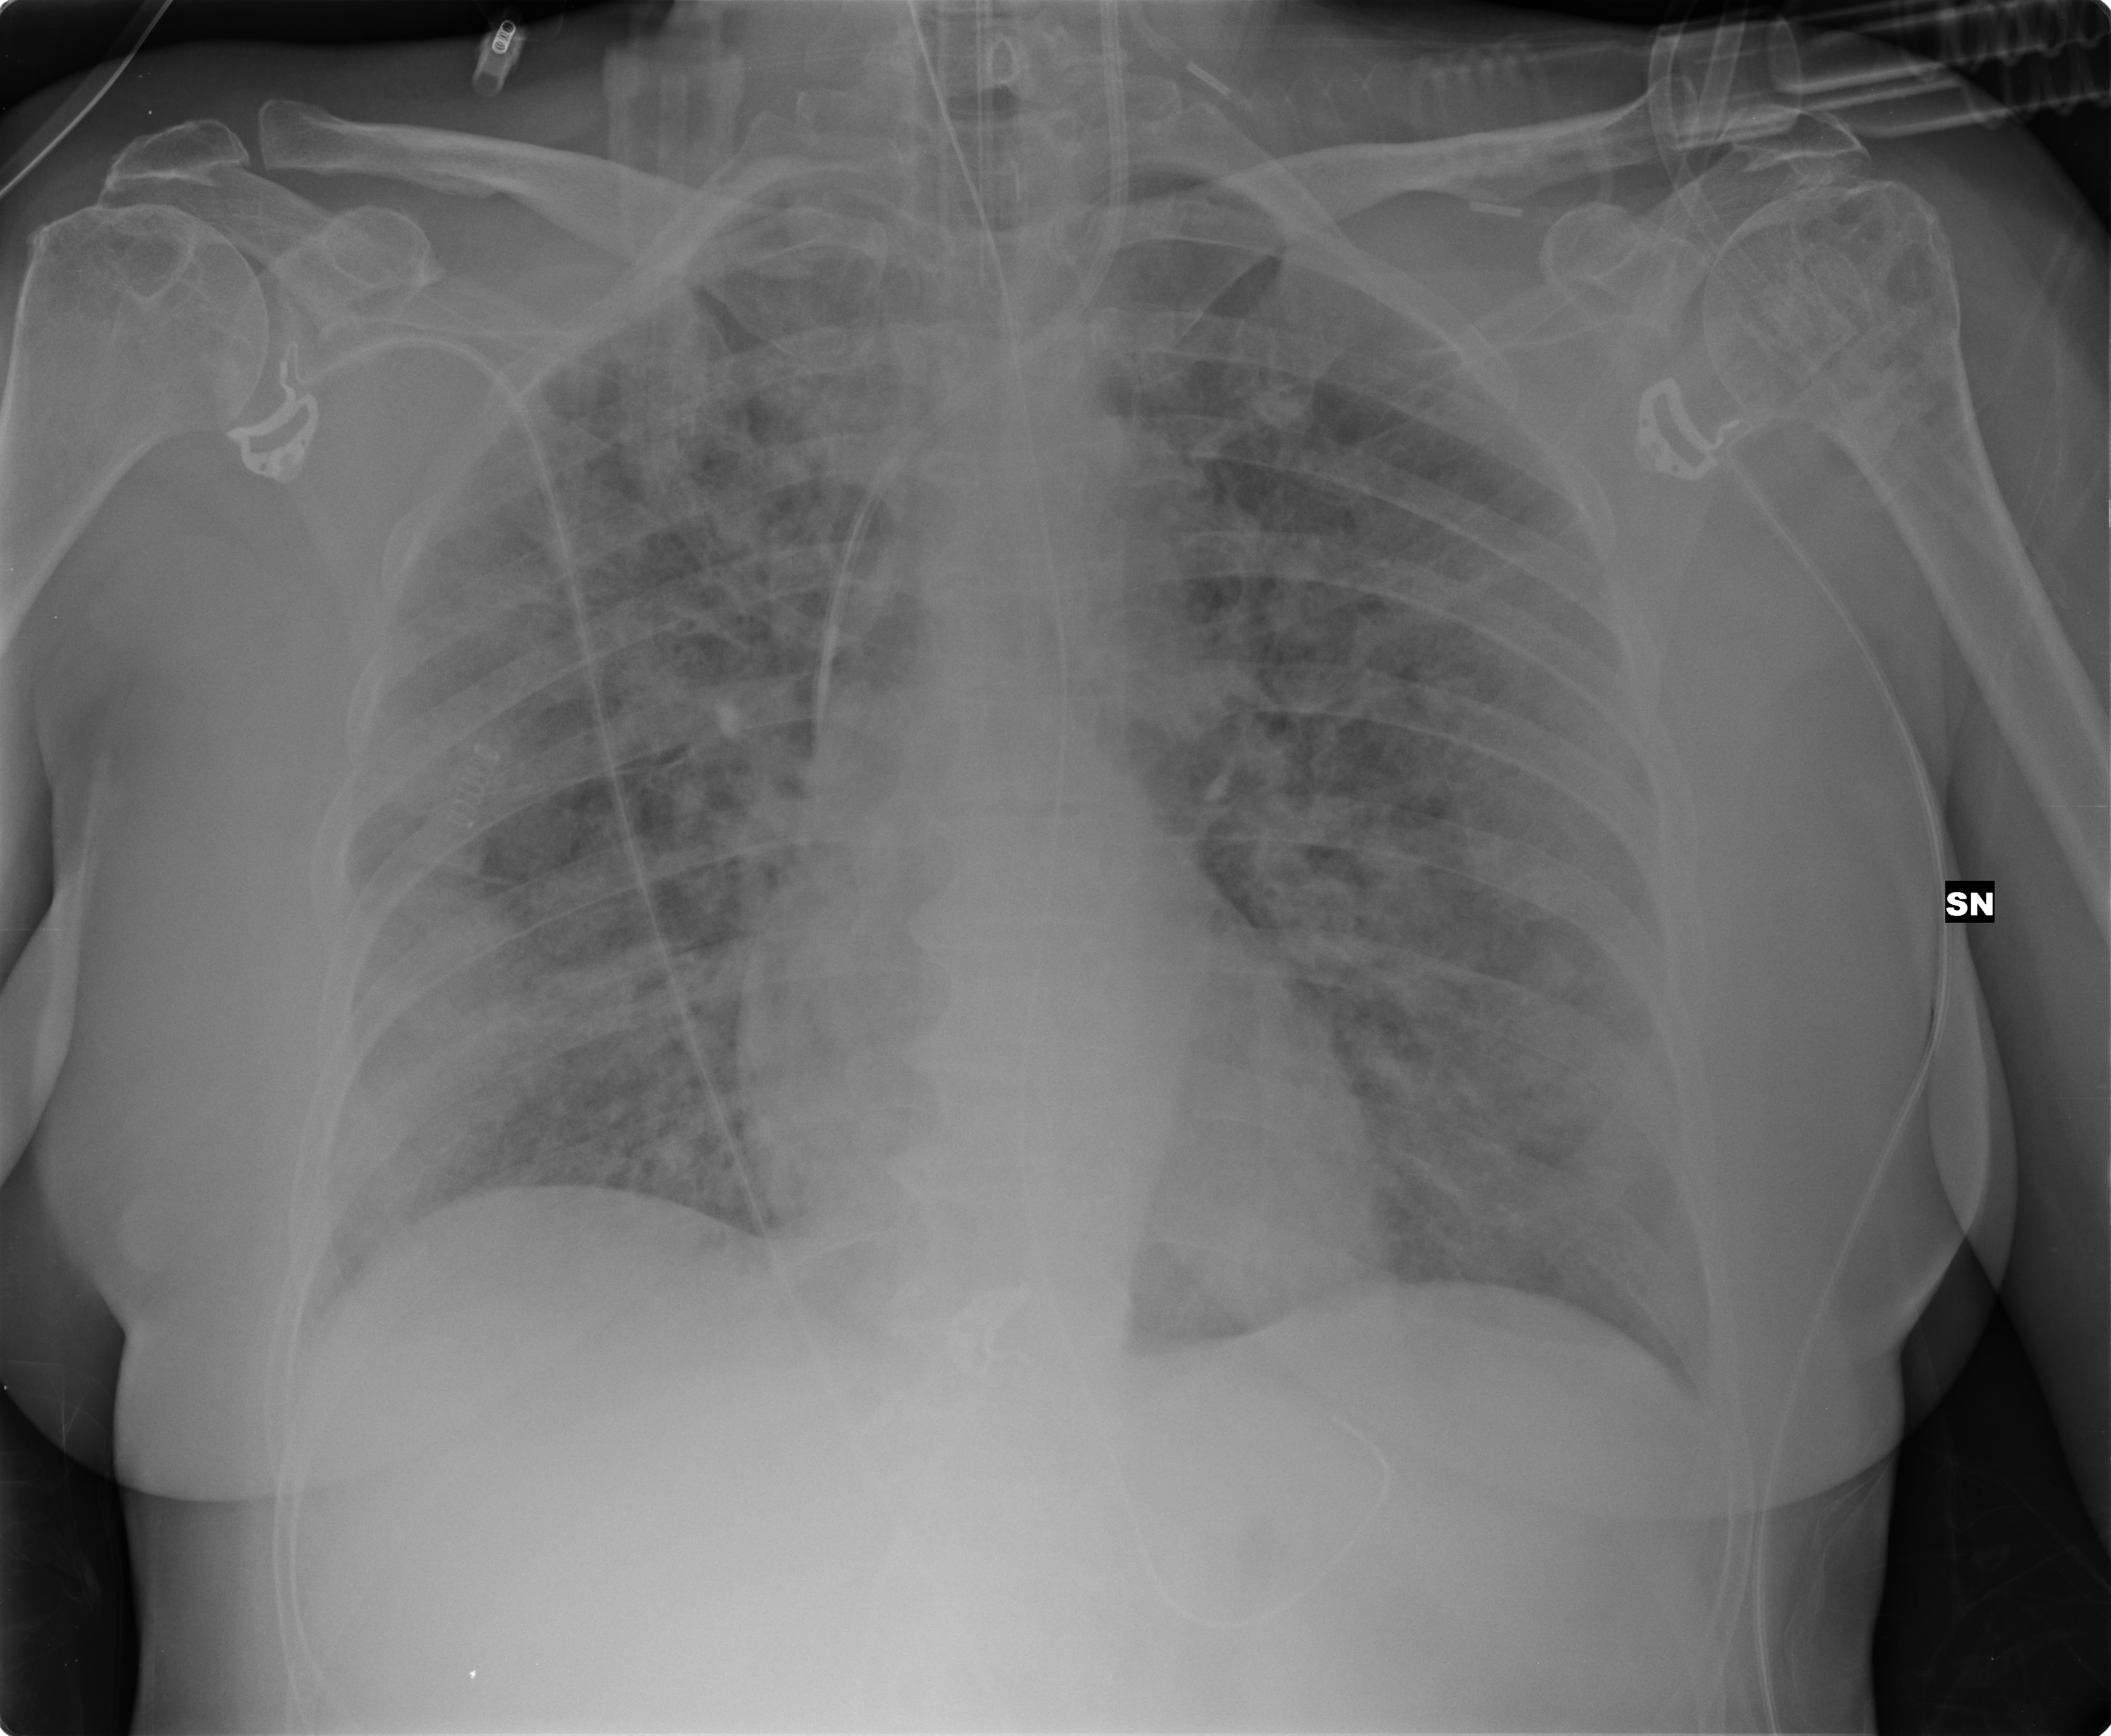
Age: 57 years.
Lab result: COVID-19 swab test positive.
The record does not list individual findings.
{"study": "chest radiograph", "patient_sex": "female", "radiologist_label": "abnormal finding present"}